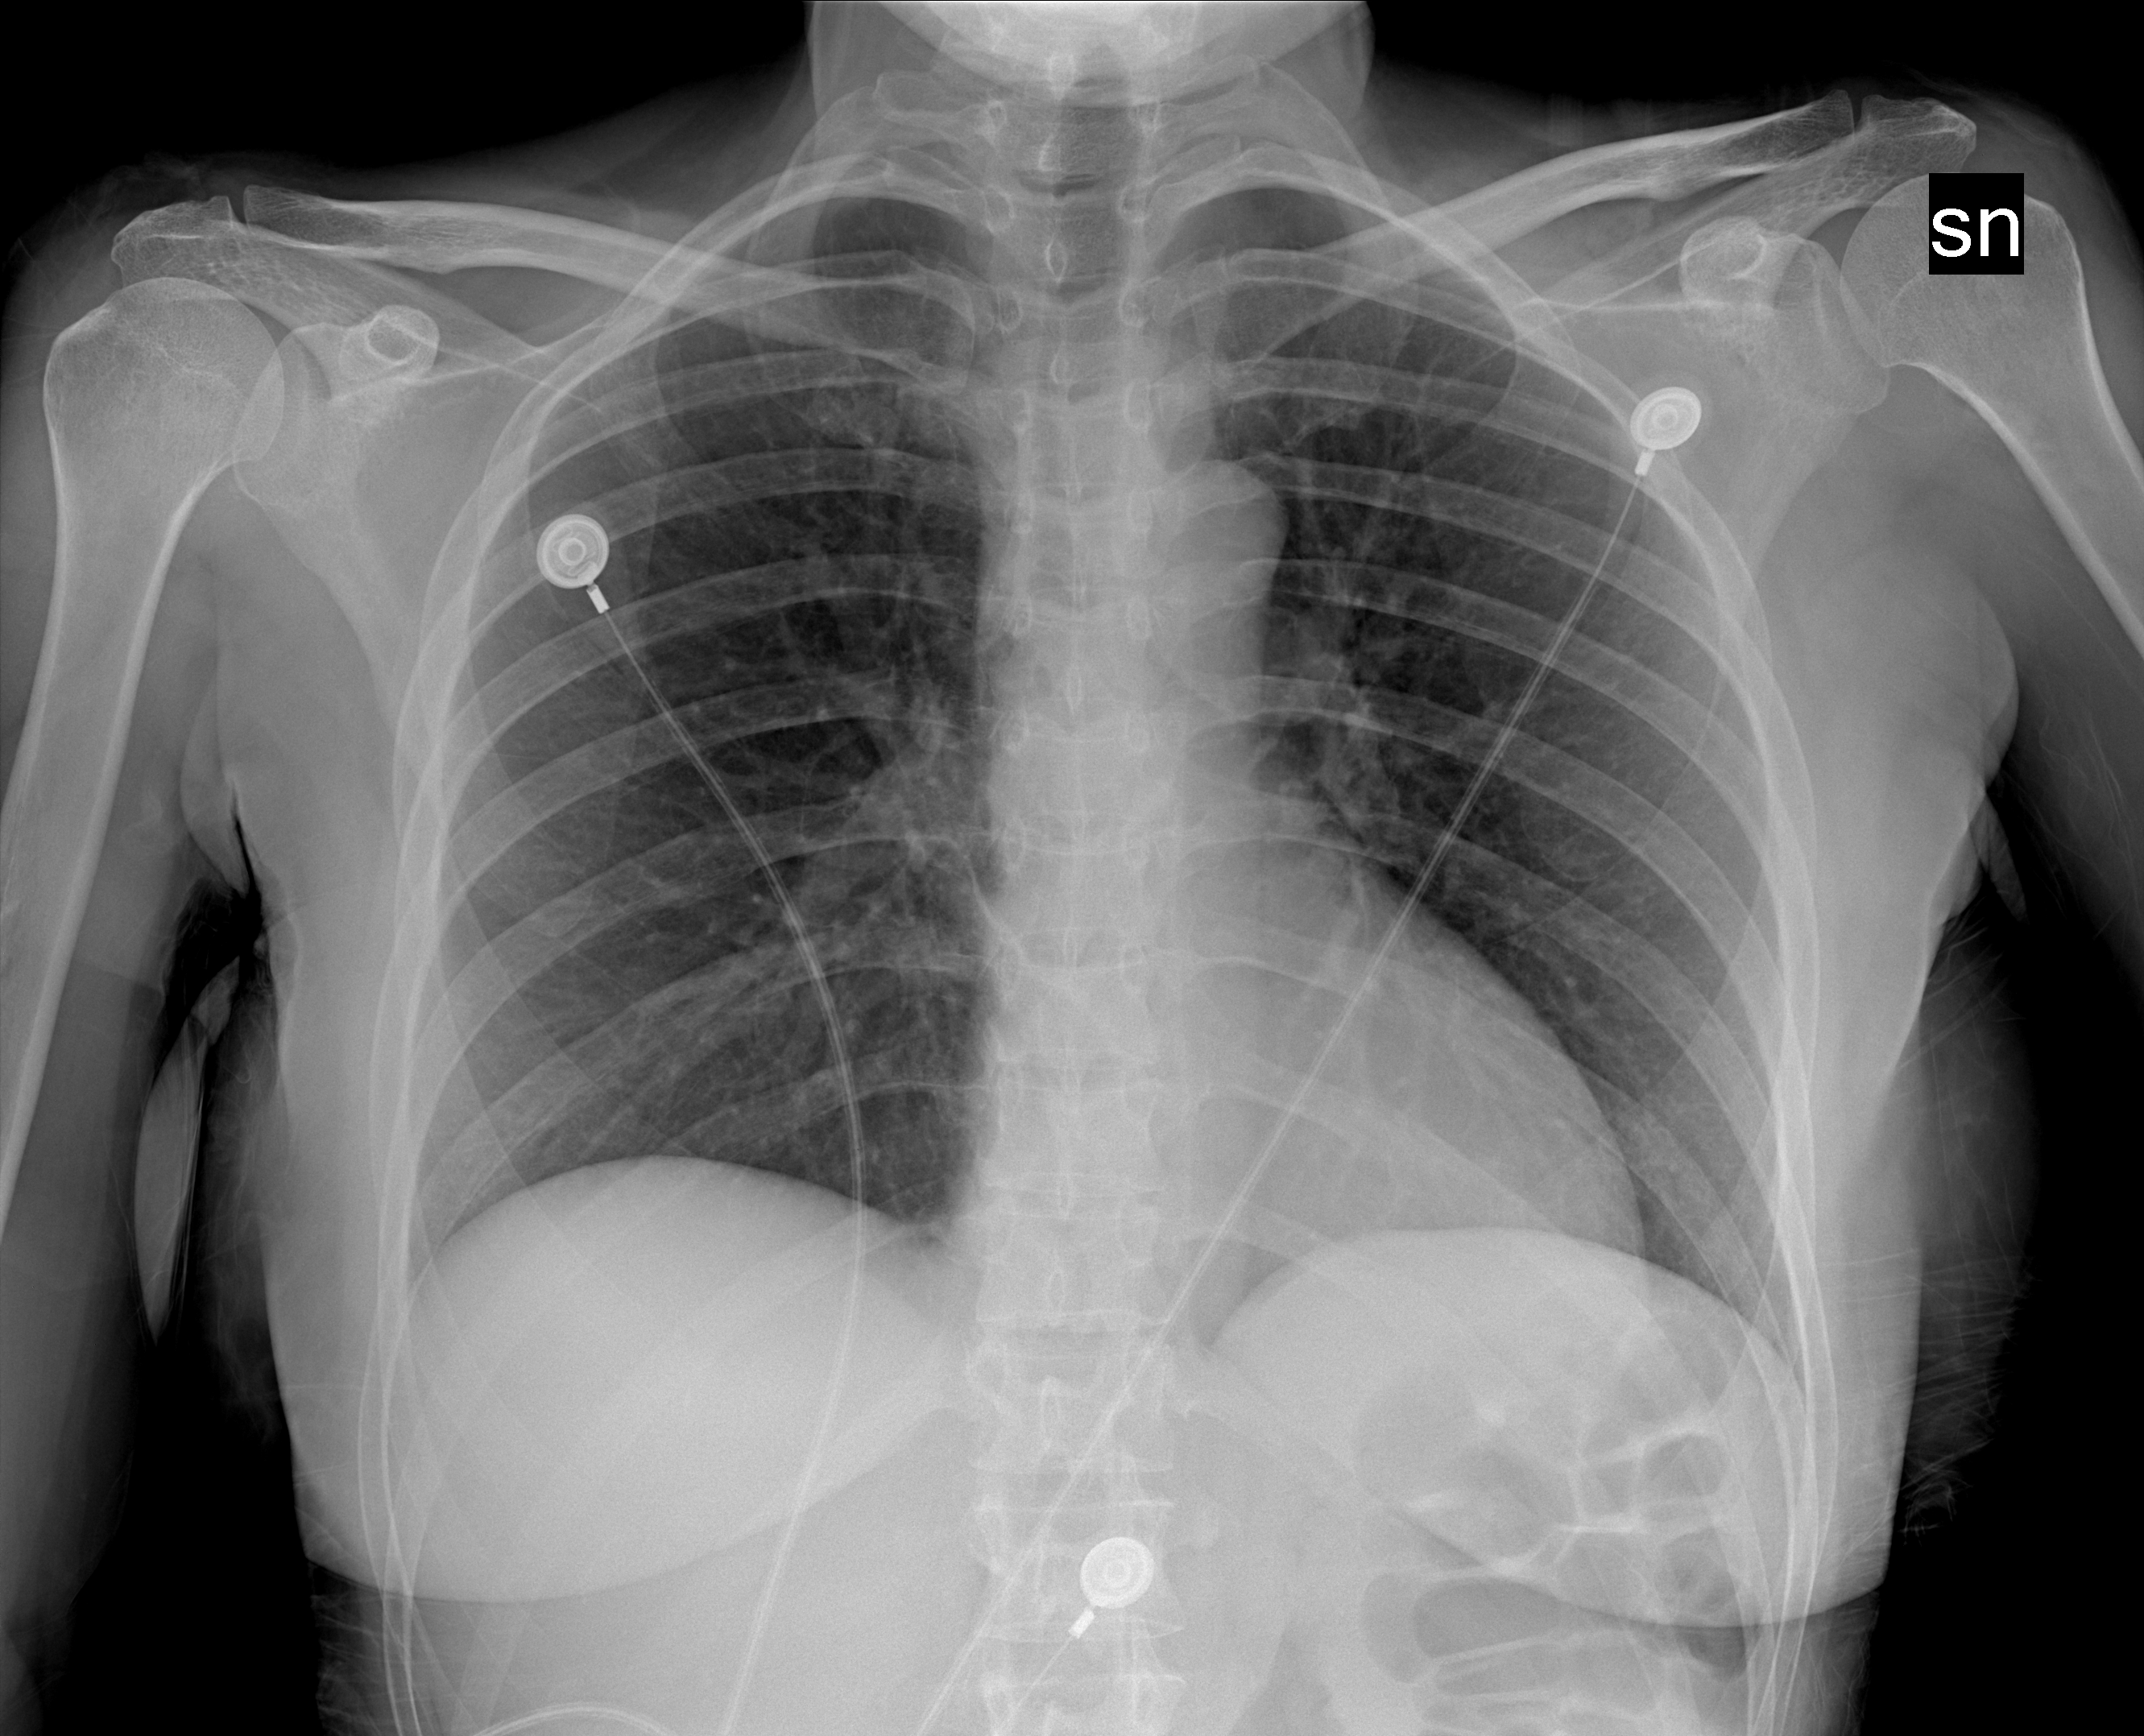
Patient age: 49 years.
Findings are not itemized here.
Study: chest X-ray
View: AP
Patient sex: female
Radiologists' label: no apparent lung pathology
SARS-CoV-2 swab result: negative